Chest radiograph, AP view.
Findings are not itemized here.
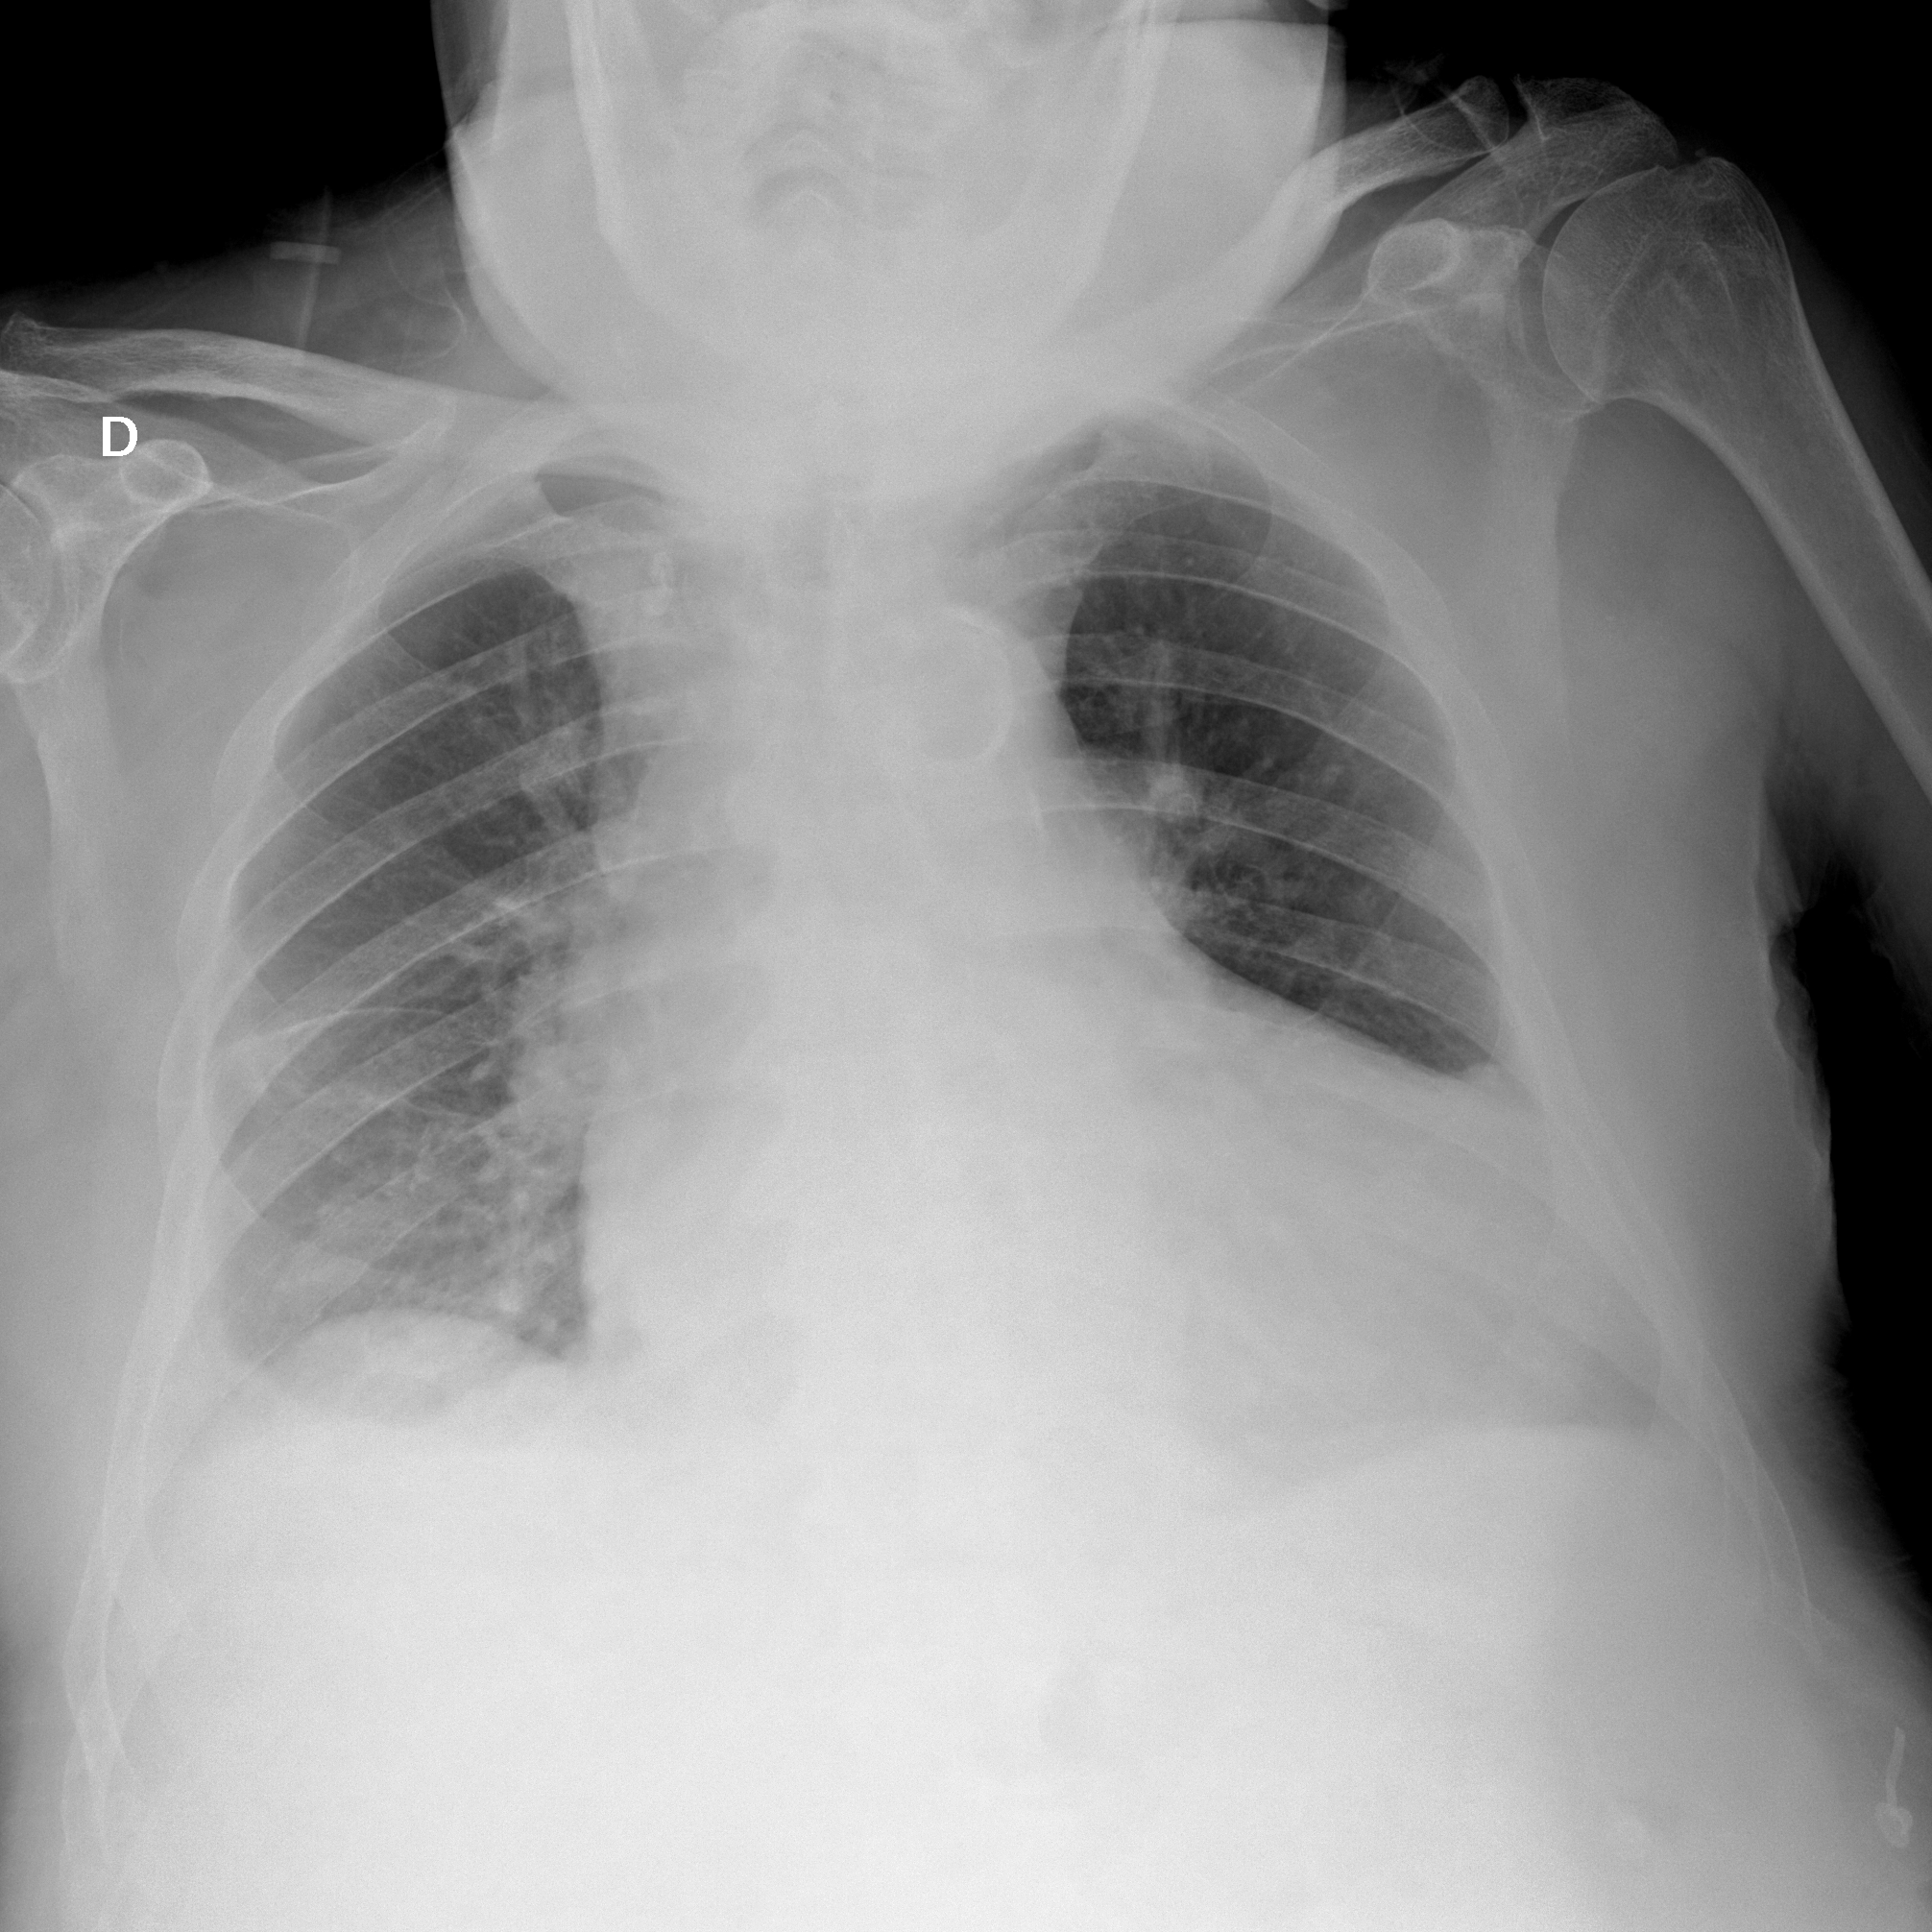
COVID-19 swab: negative (virus not detected)
Recorded assessment: abnormal (finding recorded)